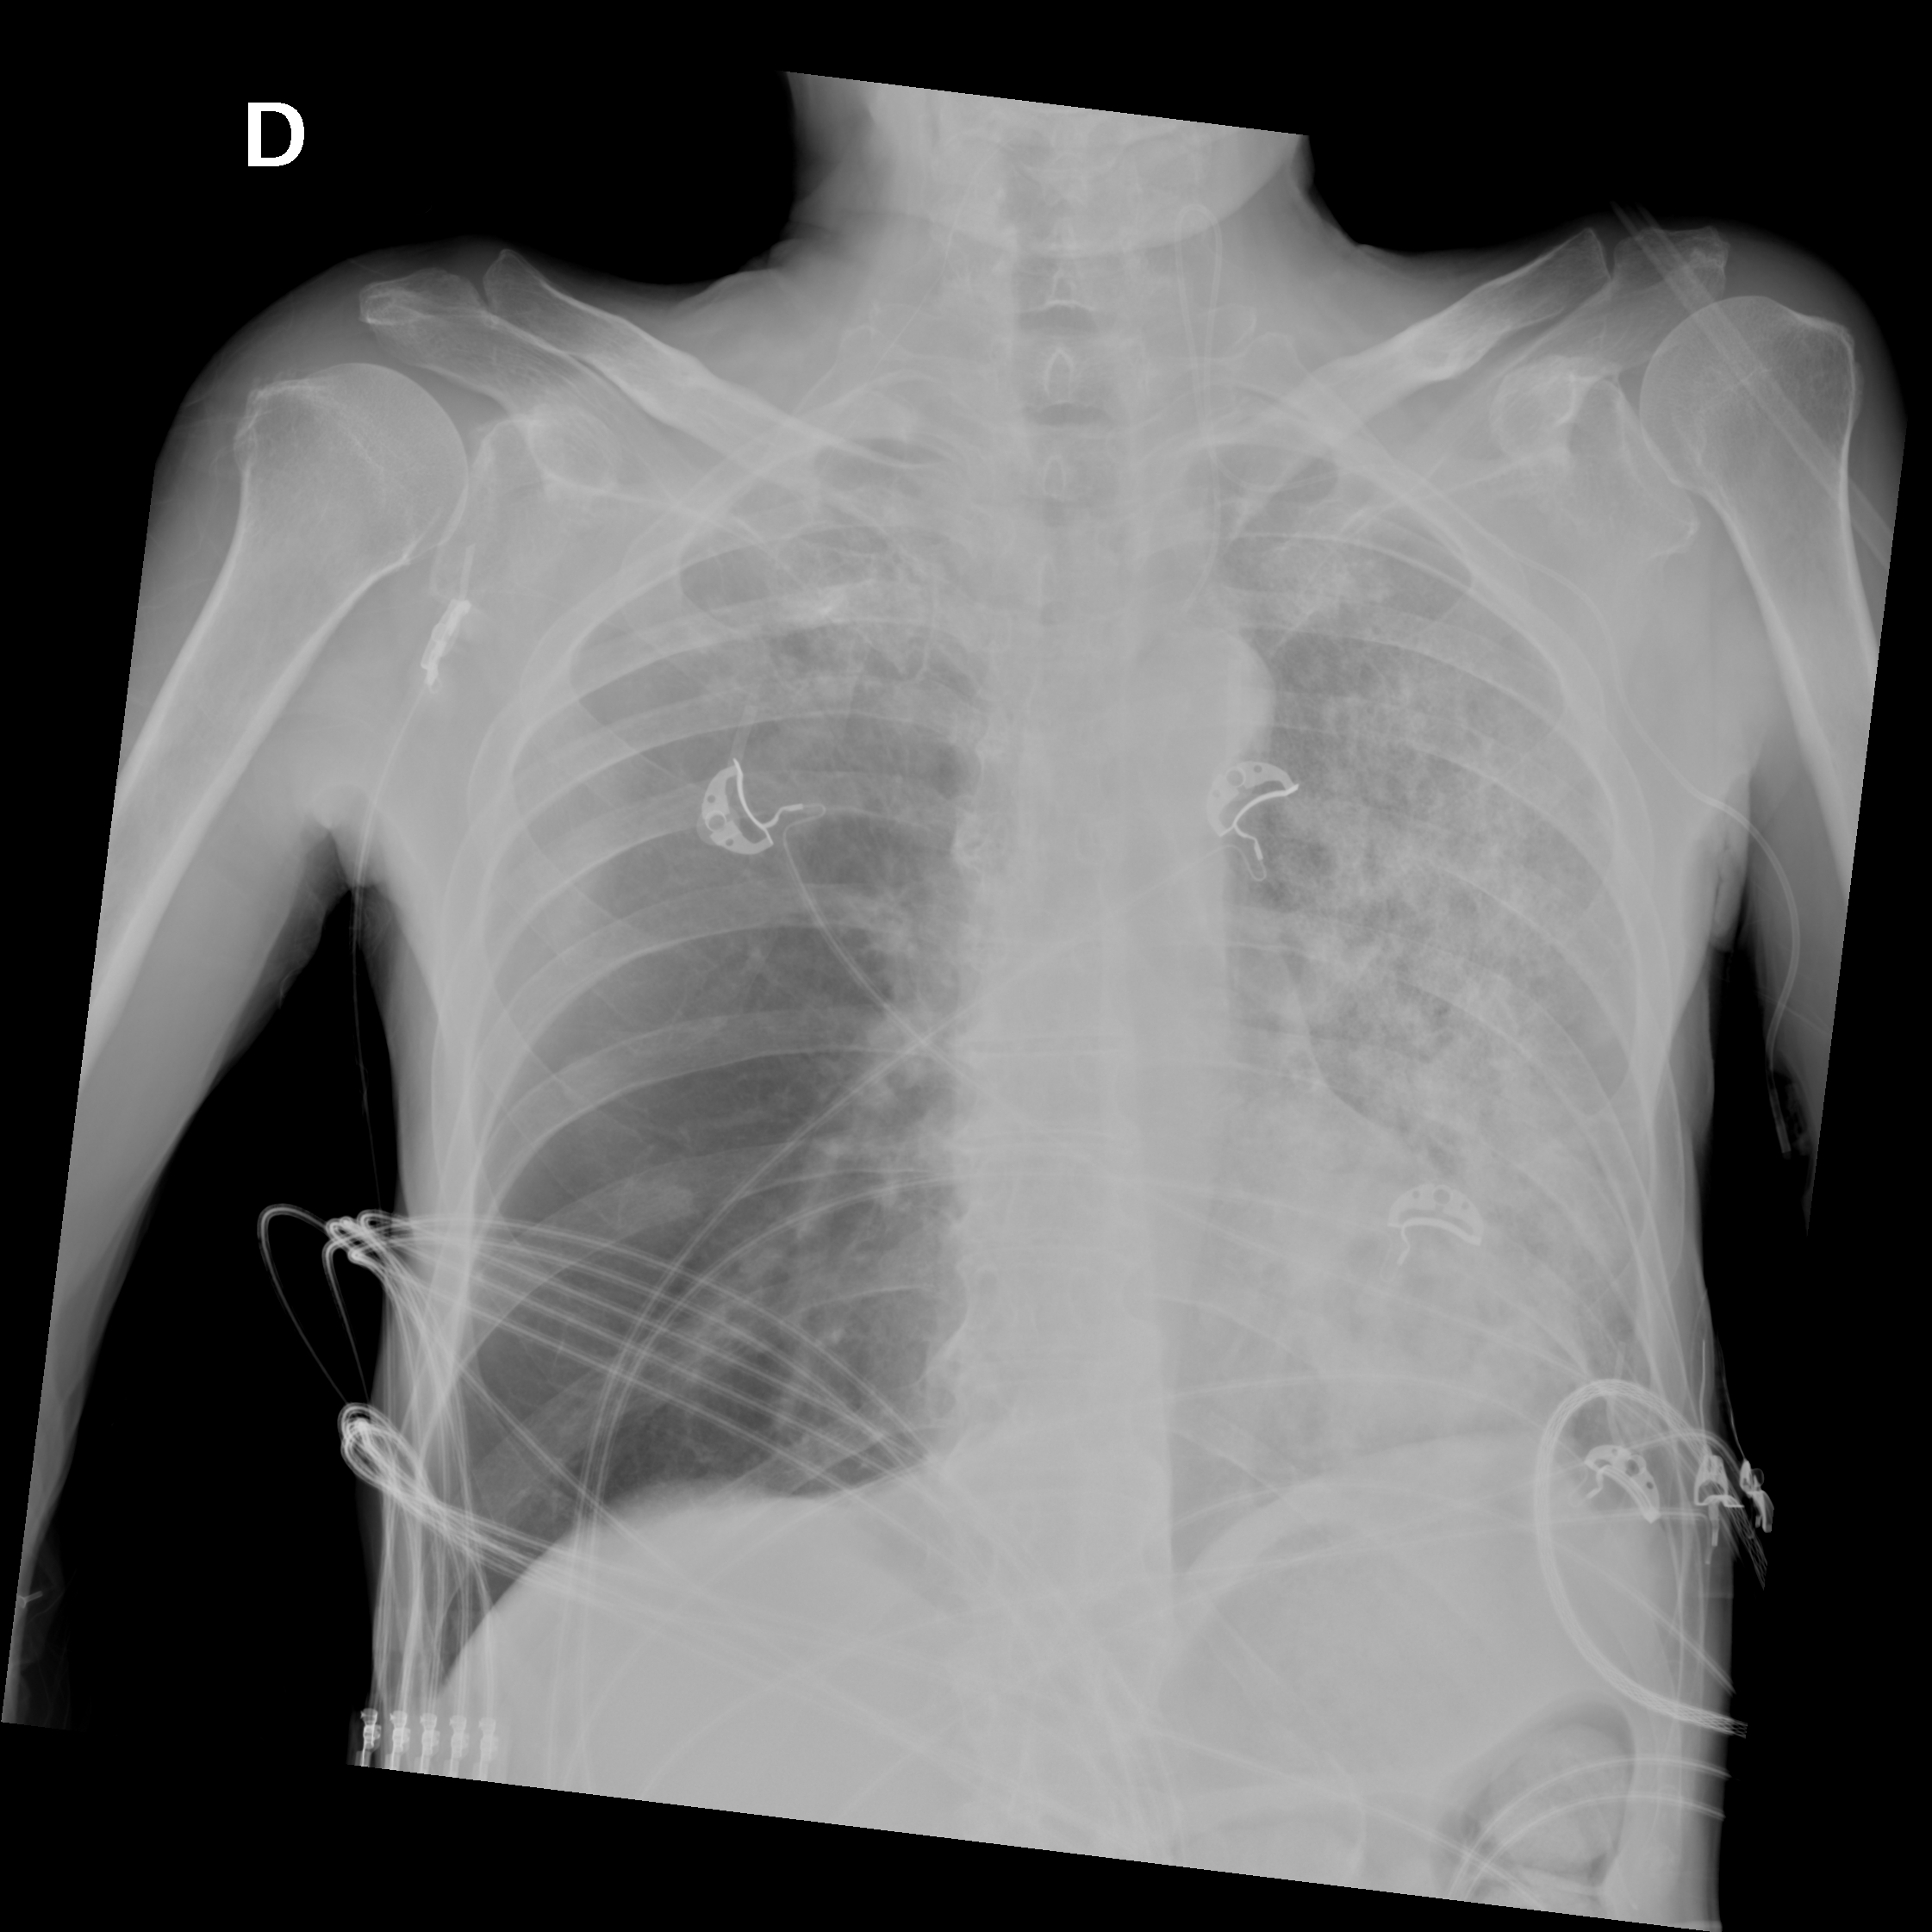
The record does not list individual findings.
Chest radiograph, AP view.
SARS-CoV-2 swab:
Positive.